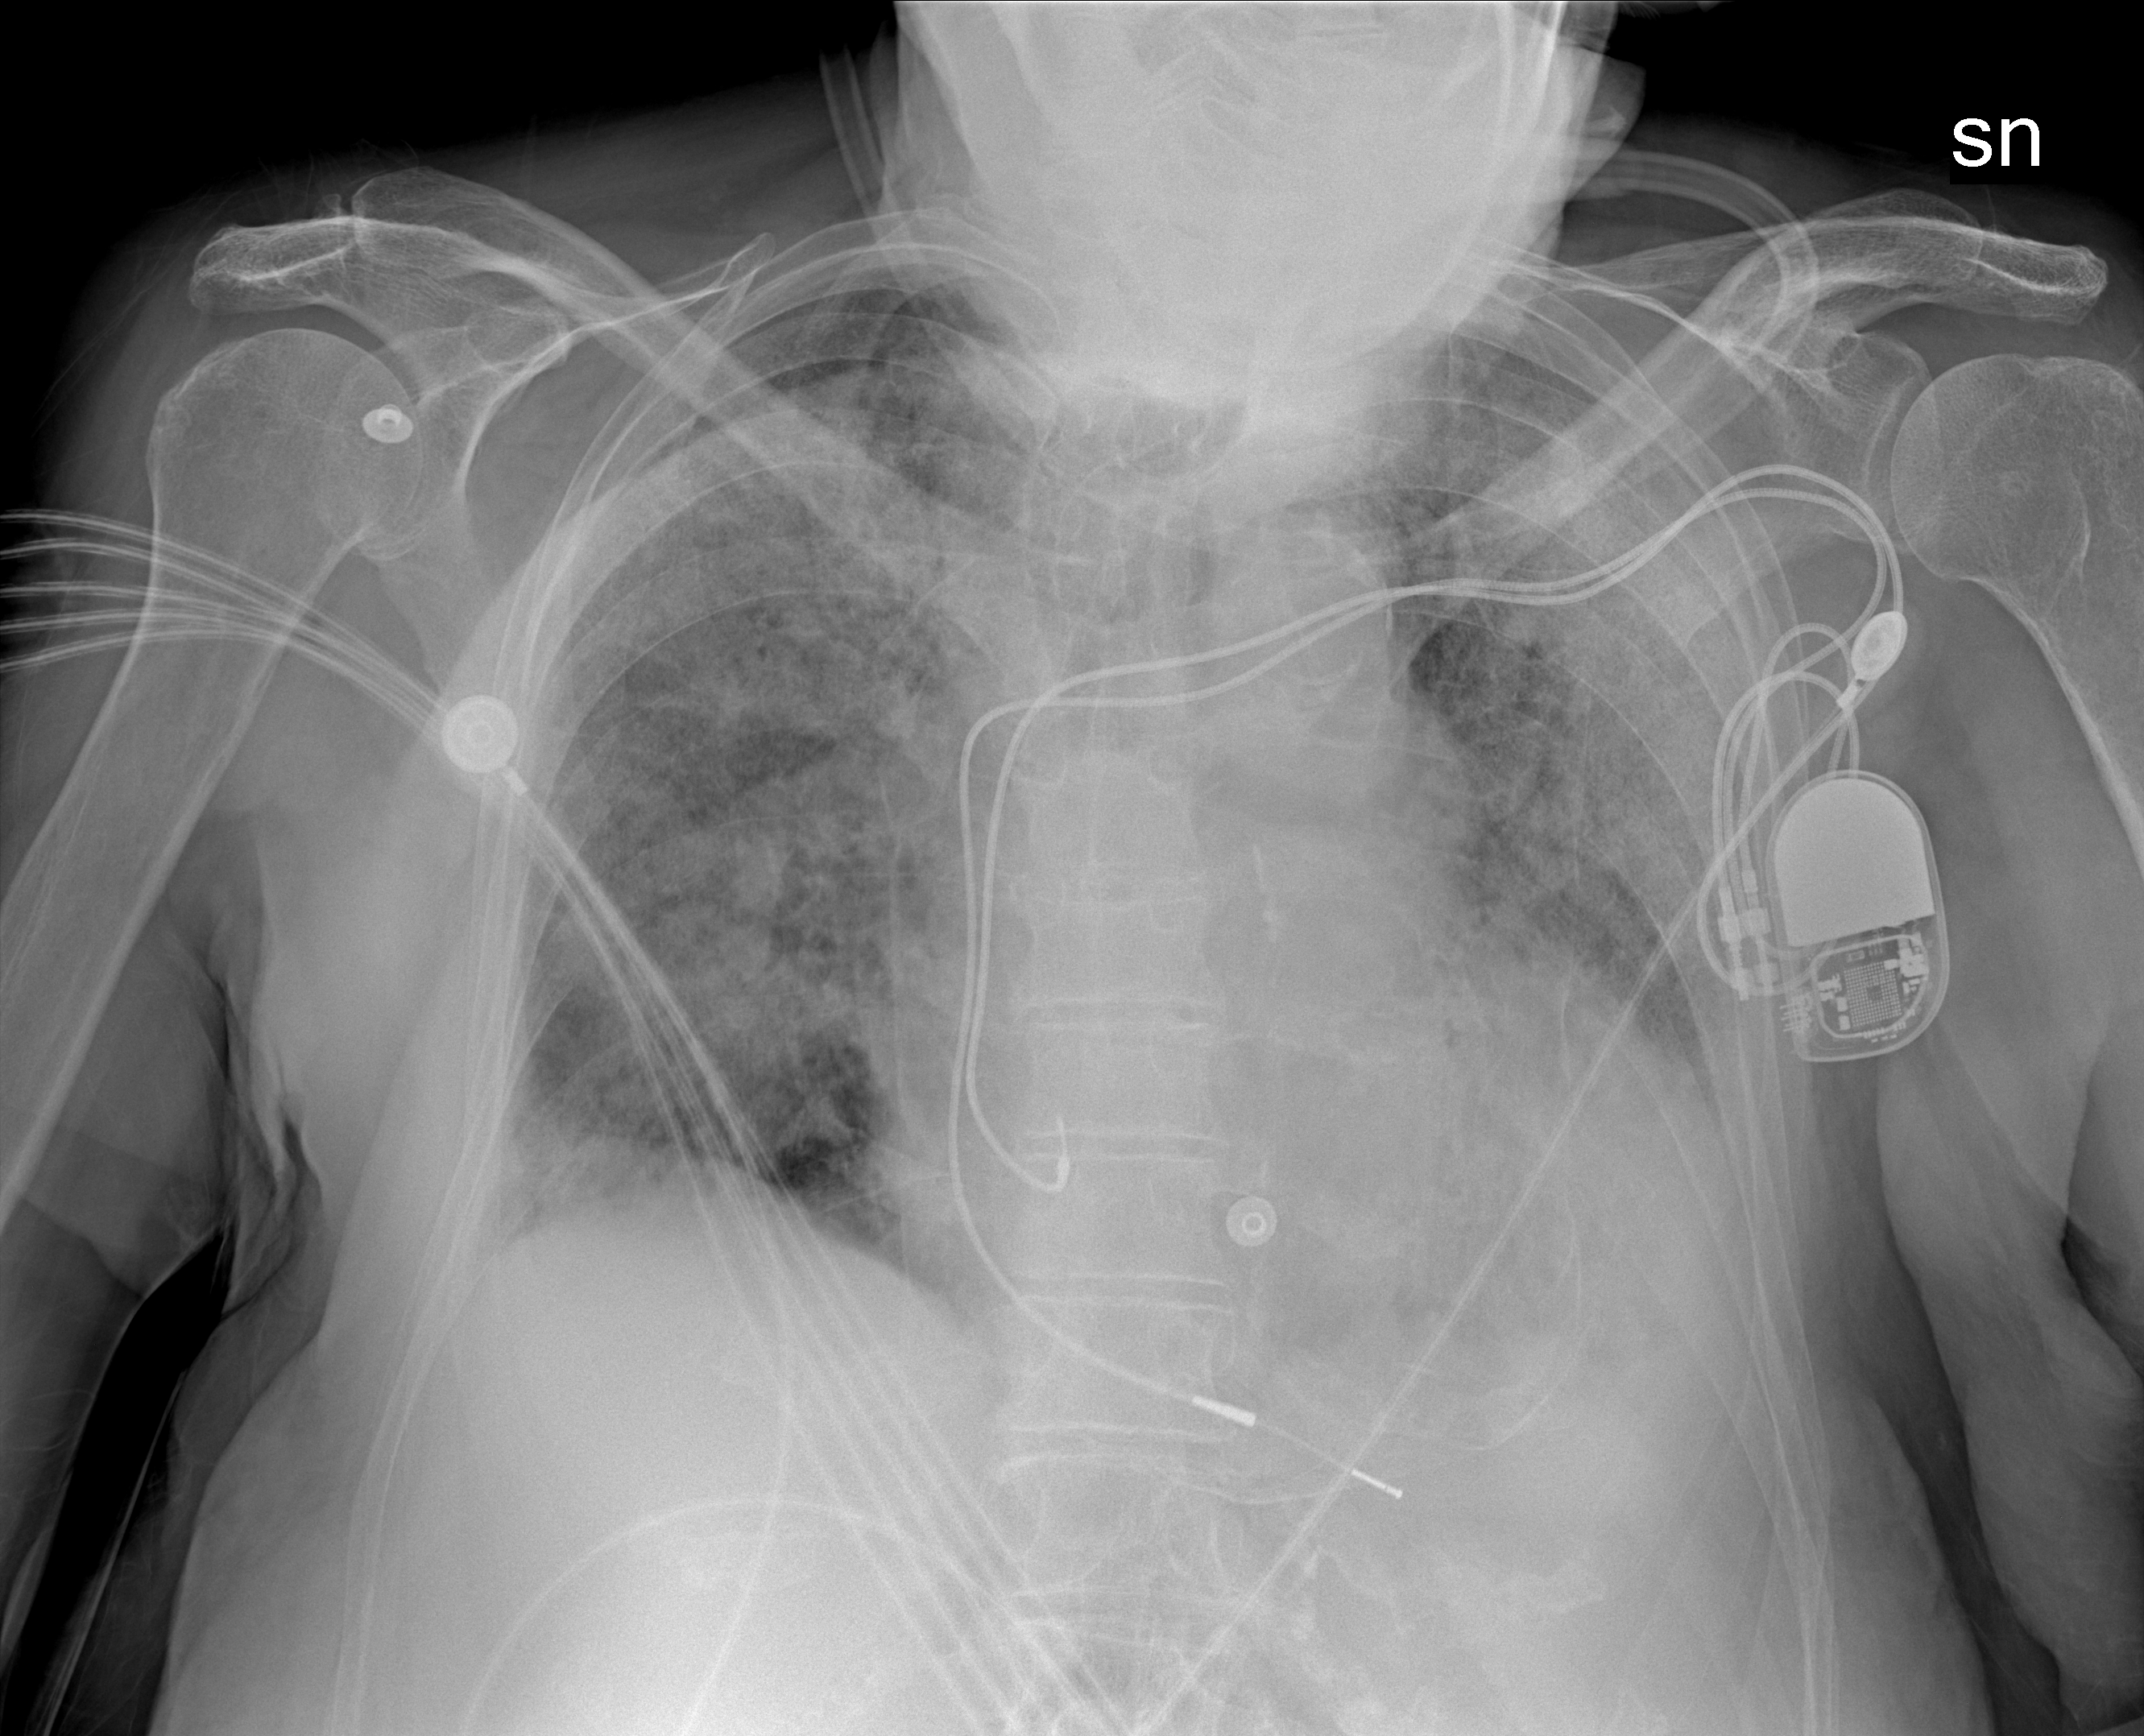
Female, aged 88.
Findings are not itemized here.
Examination: chest radiograph.
A nasopharyngeal swab confirmed SARS-CoV-2 infection in this patient.
A radiological abnormality was recorded on review by radiologists.